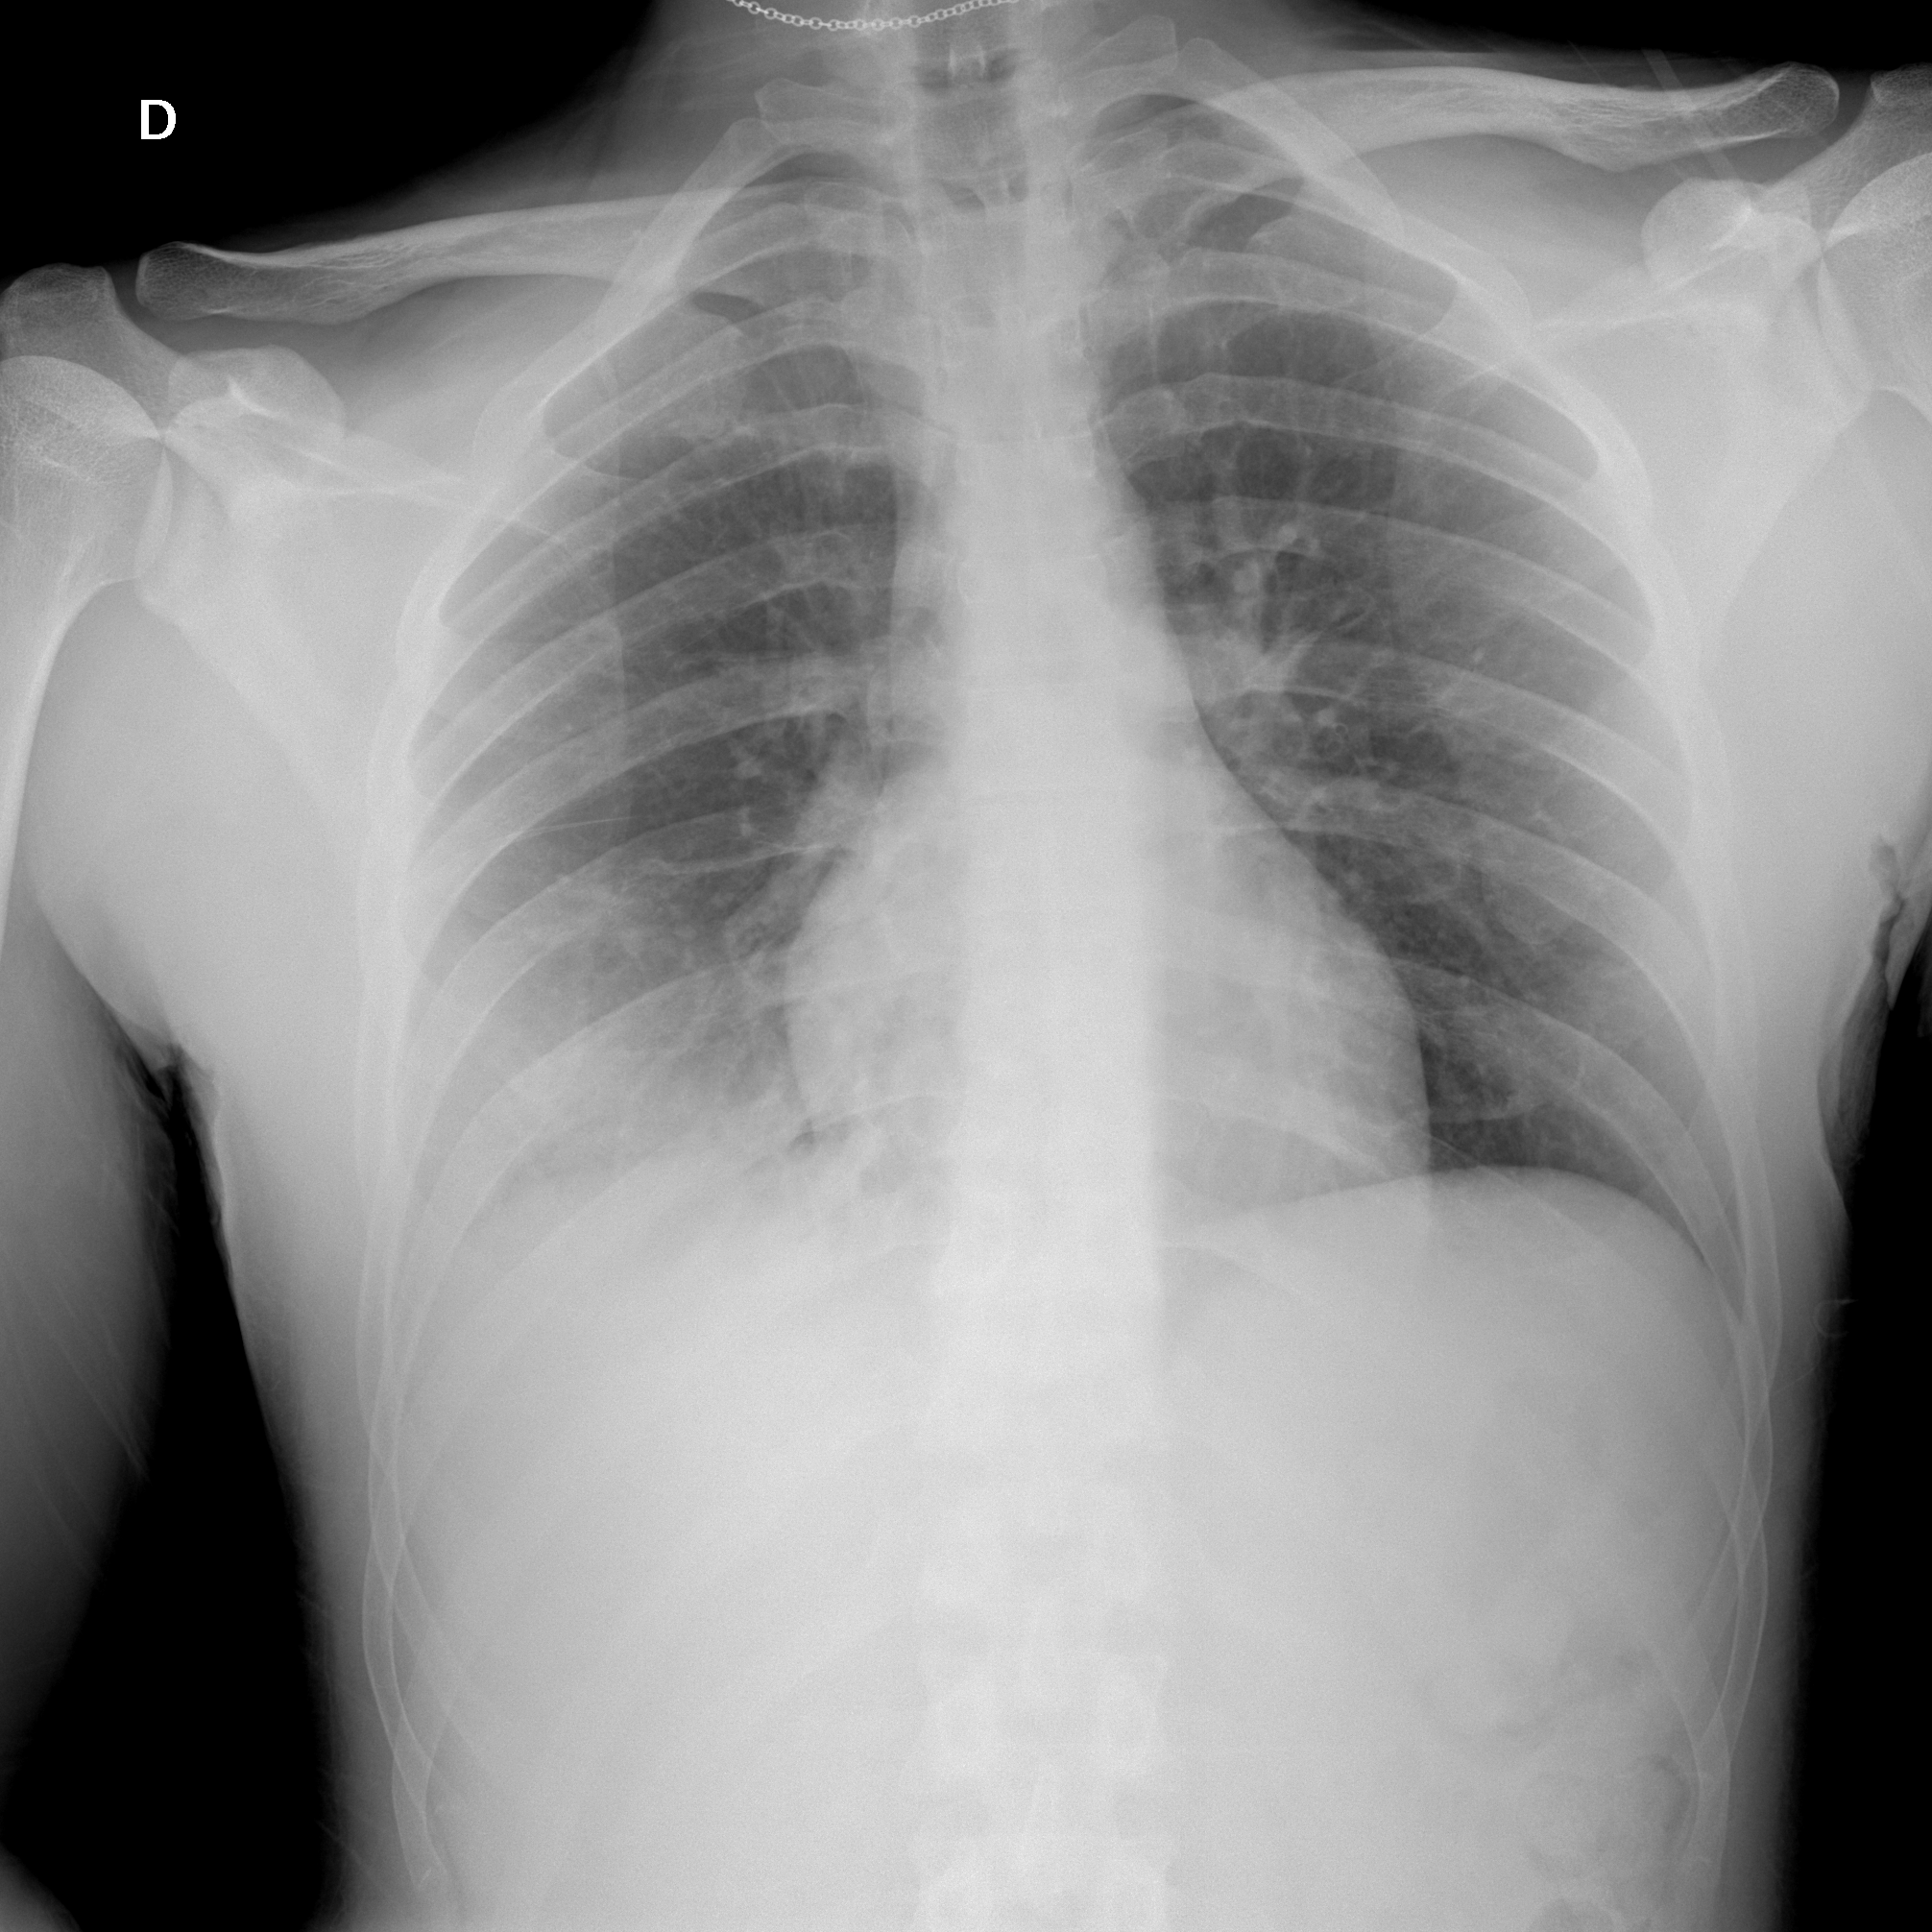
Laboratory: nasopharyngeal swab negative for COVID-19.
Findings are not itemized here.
Radiograph of the thorax.
At least one radiological finding was recorded.